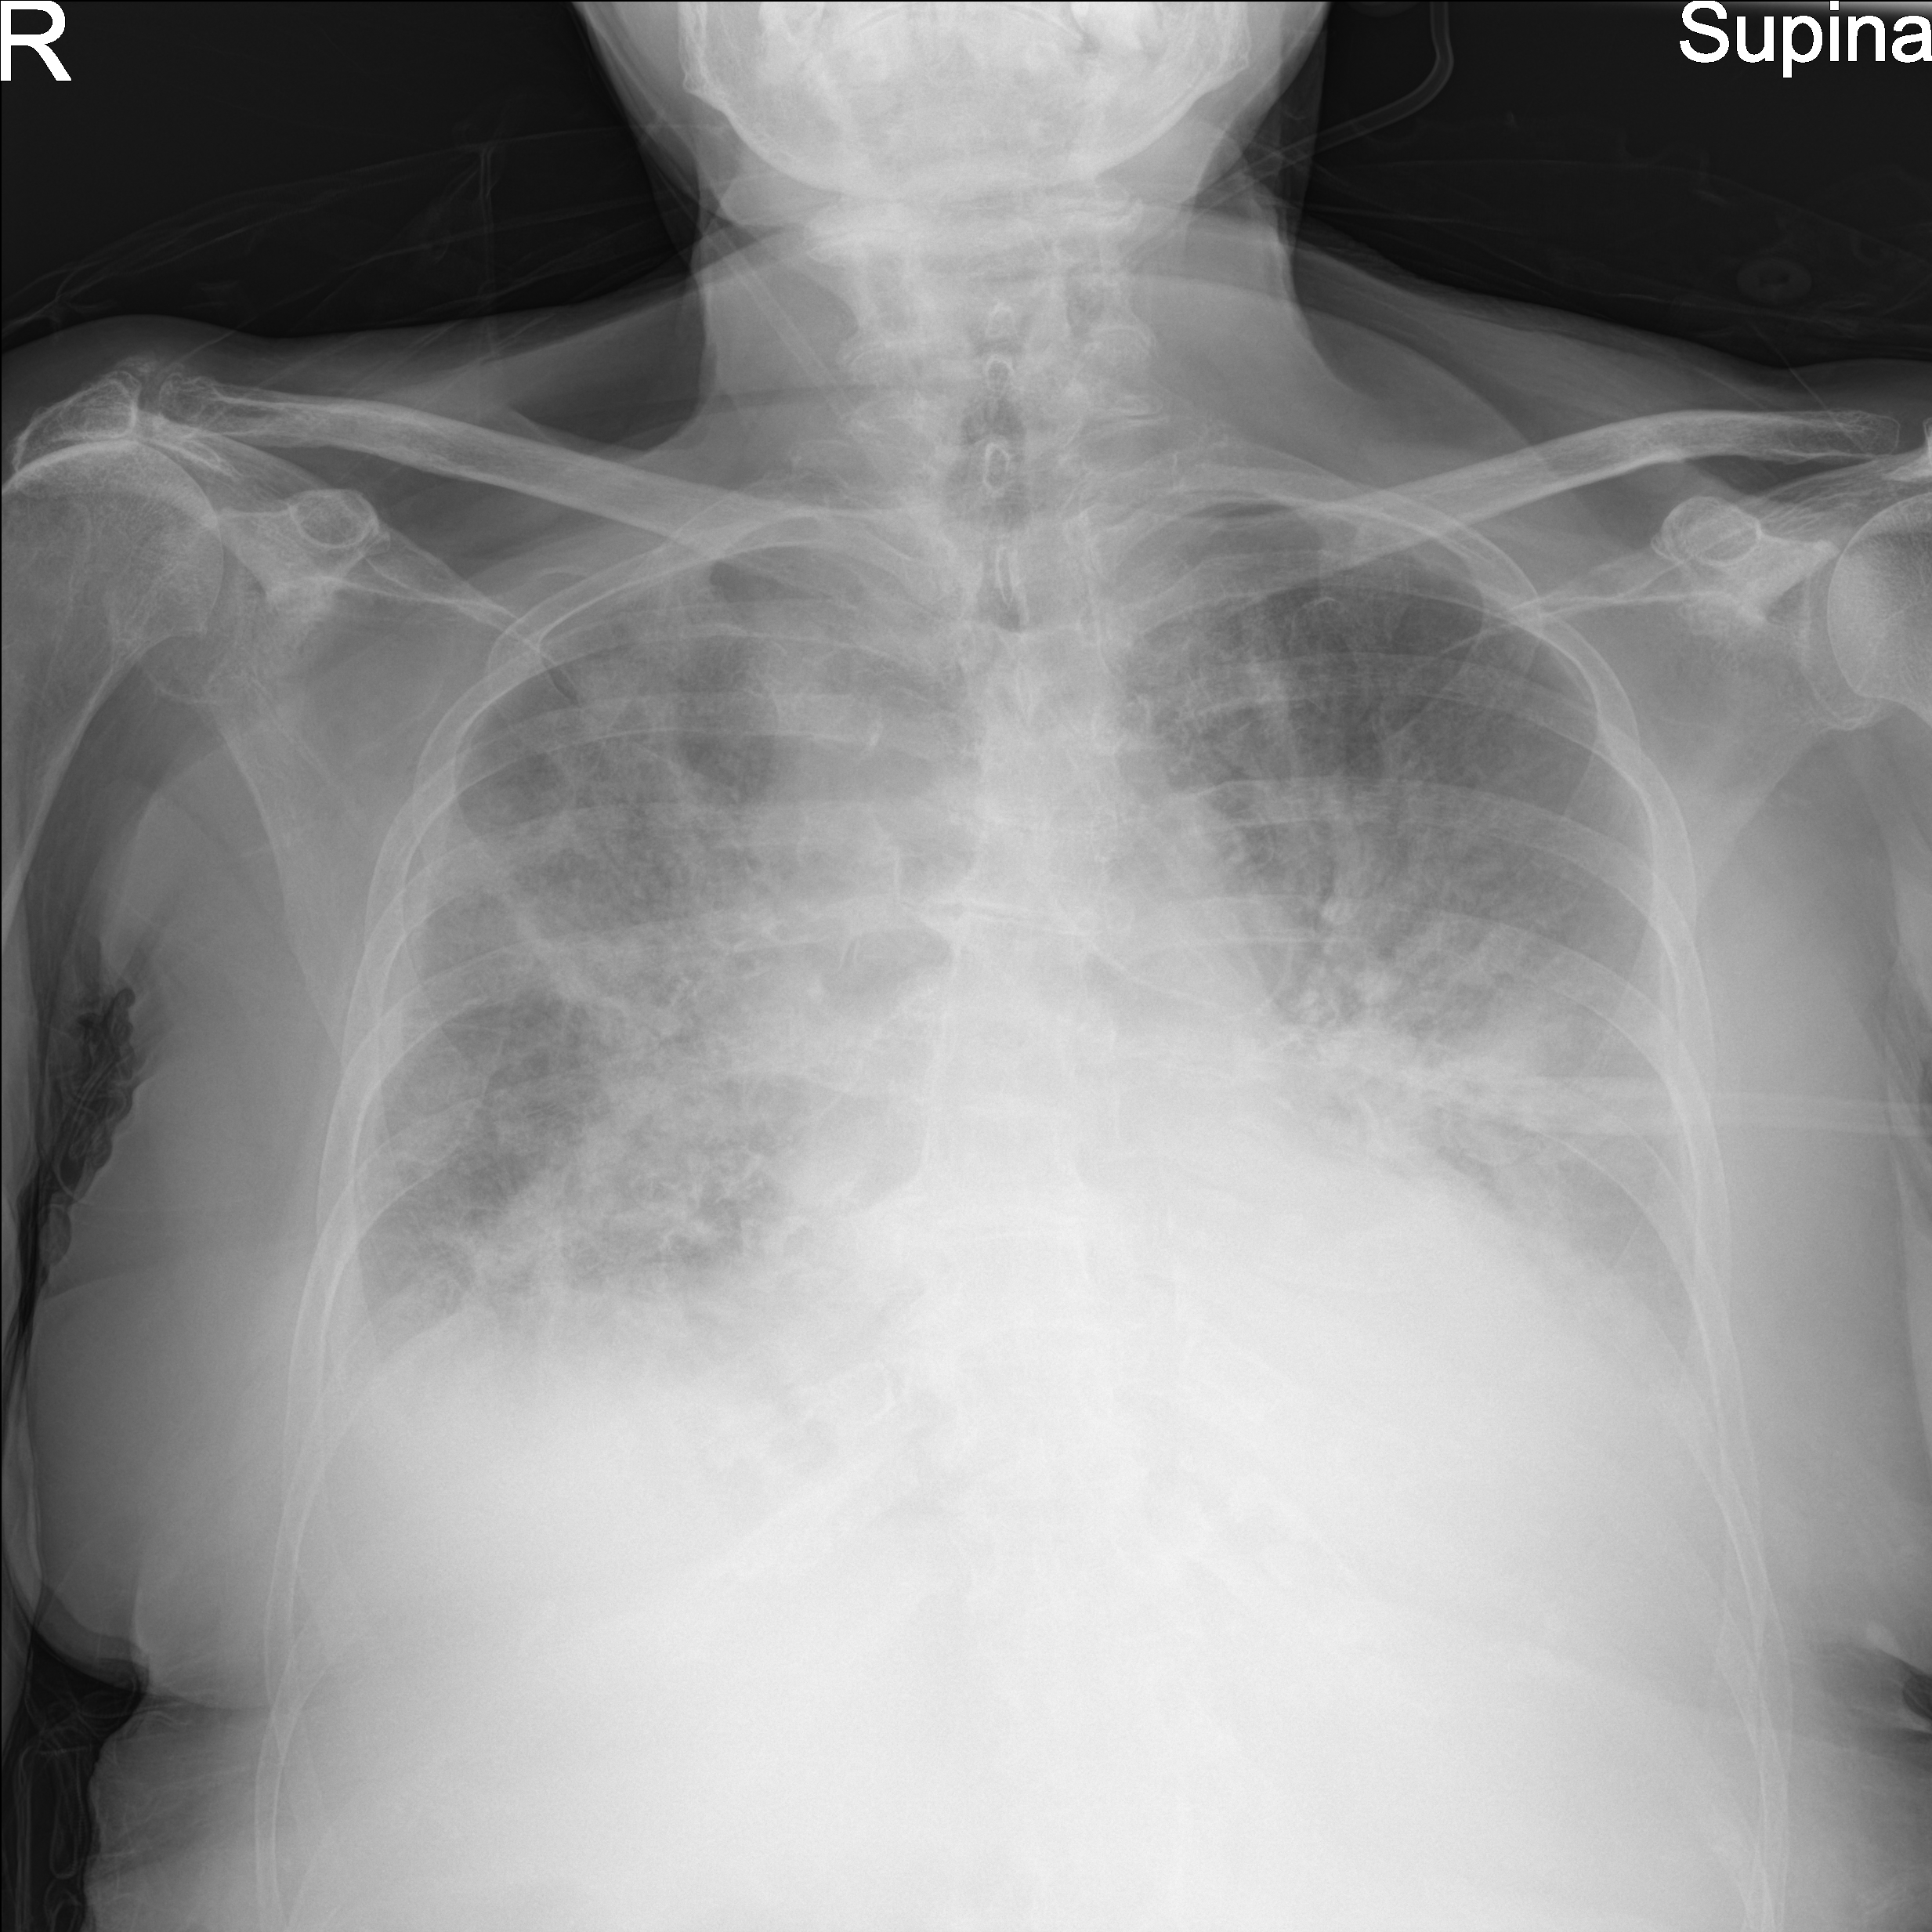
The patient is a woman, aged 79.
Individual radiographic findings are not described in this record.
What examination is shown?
This is a chest radiograph in the AP projection.
The patient tested positive for COVID-19 on a nasopharyngeal swab.